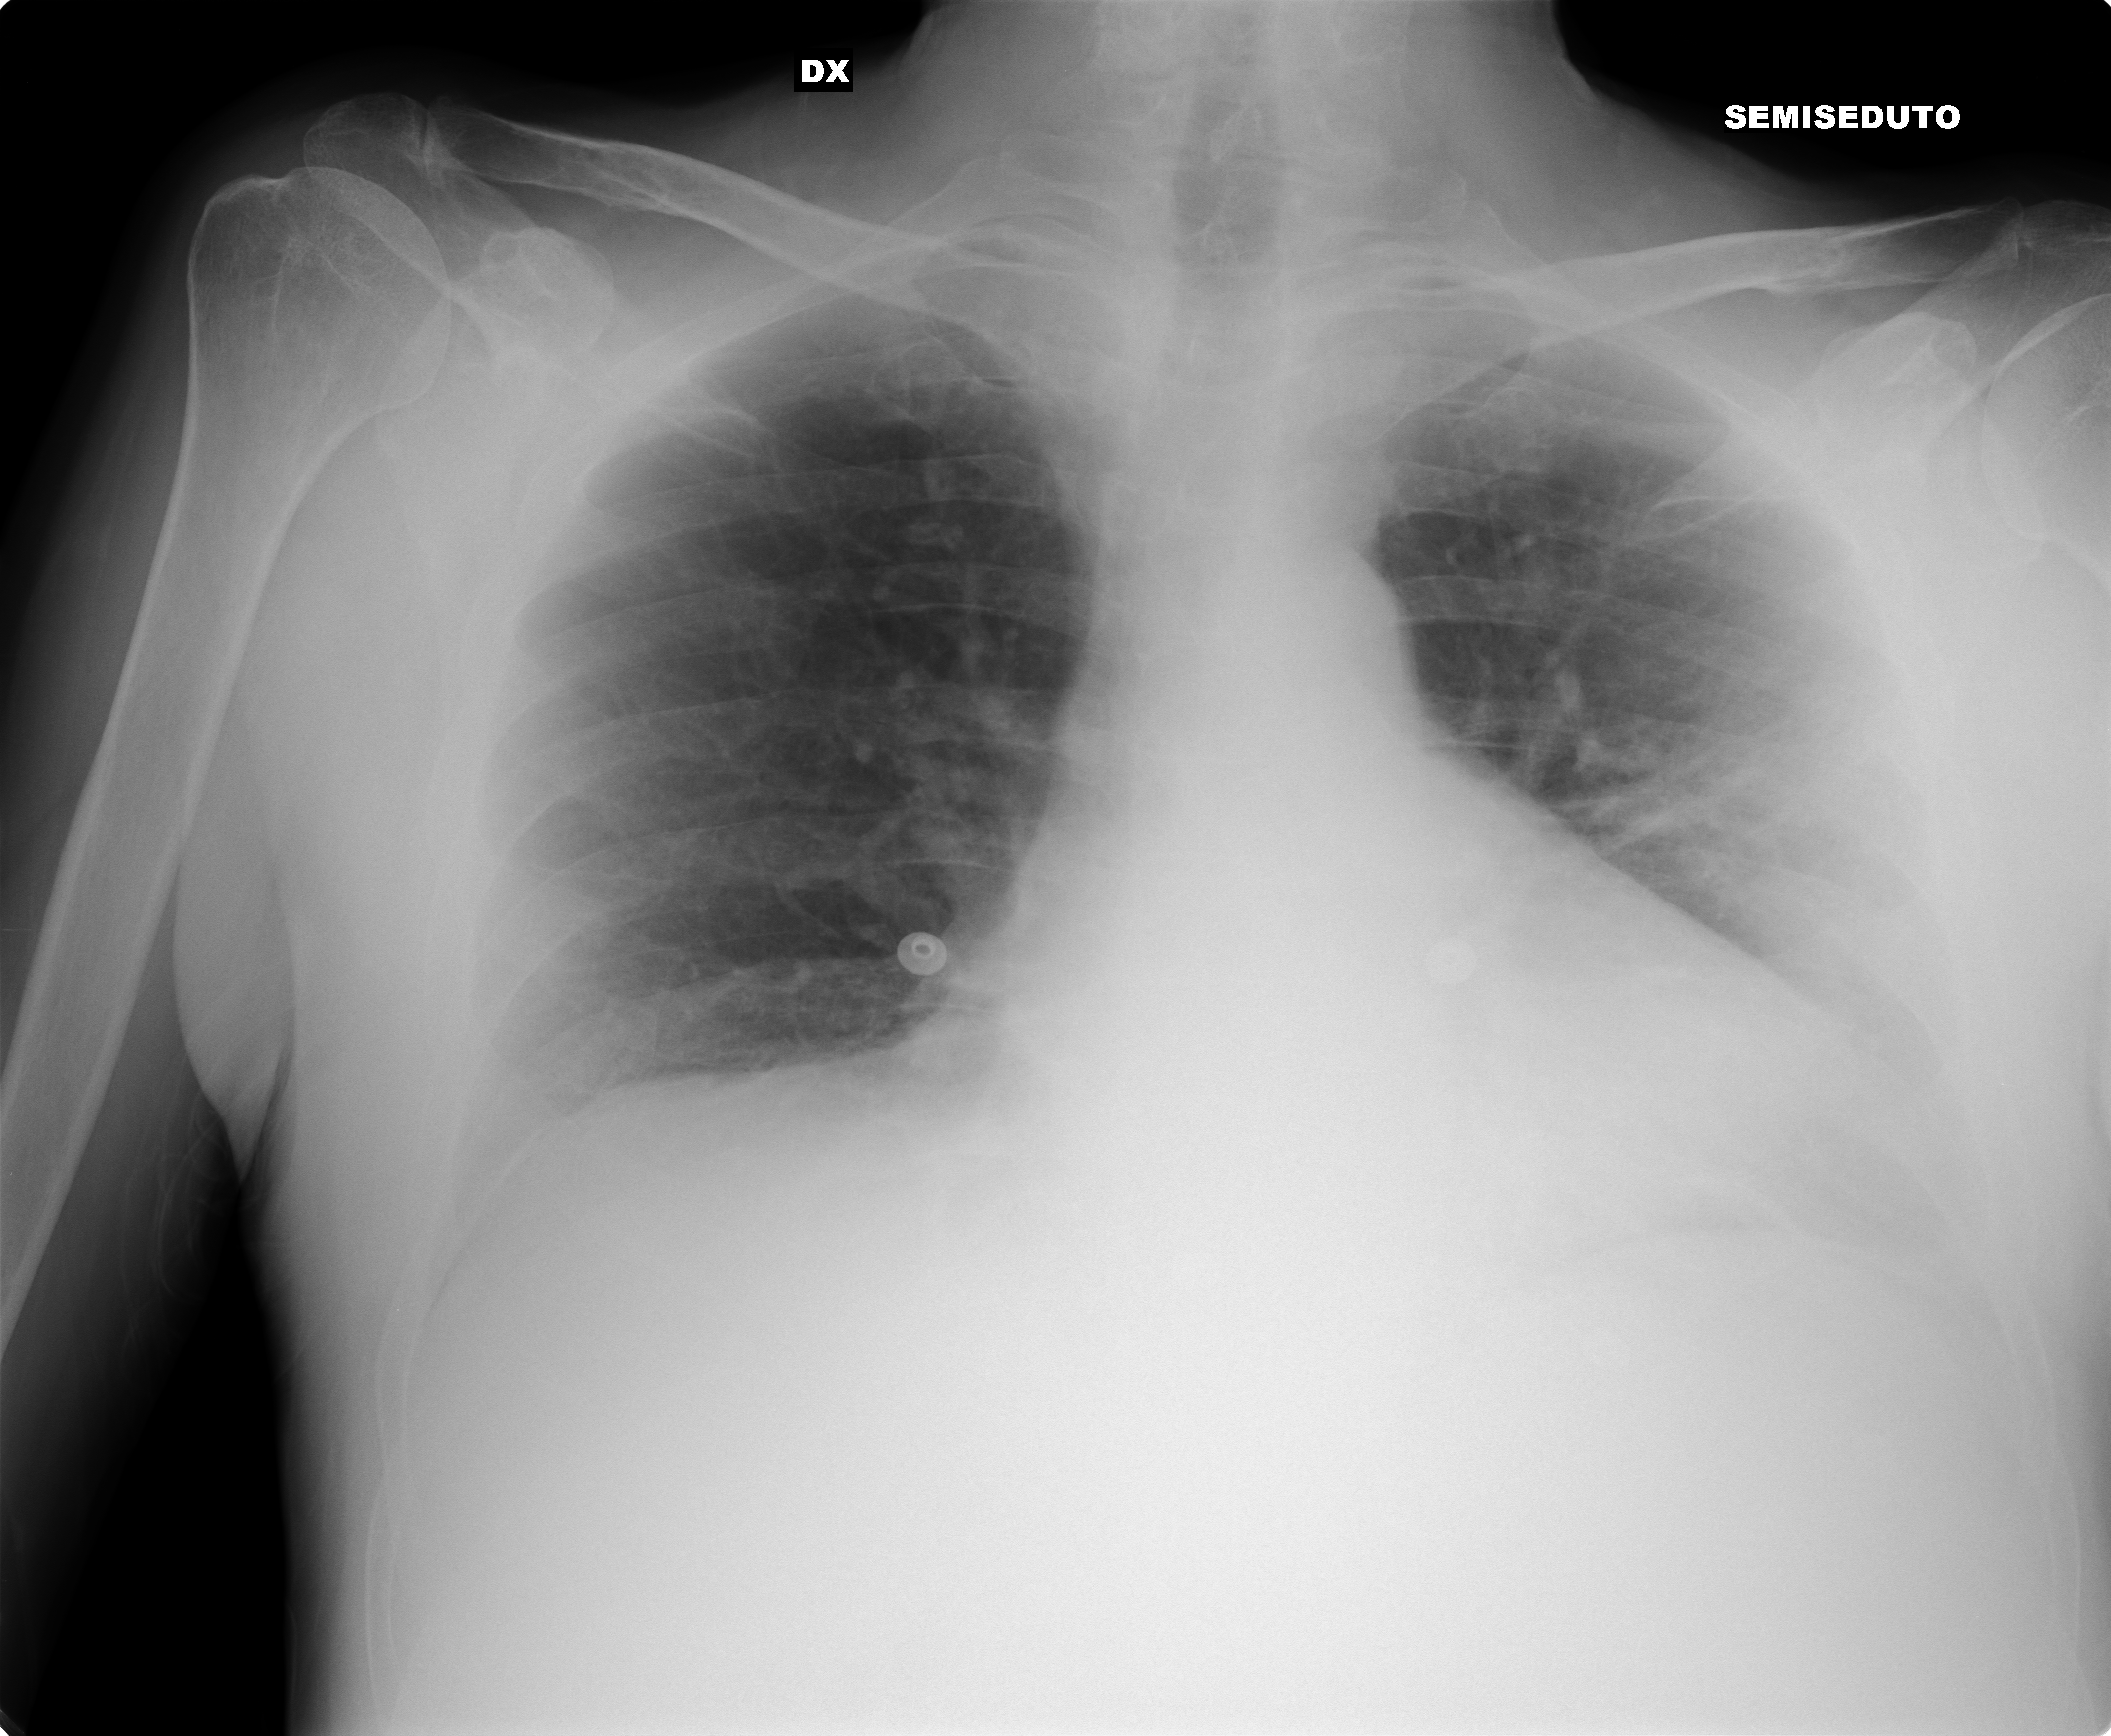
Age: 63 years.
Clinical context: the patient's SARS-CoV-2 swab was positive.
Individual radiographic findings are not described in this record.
{"exam": "chest radiograph", "sex": "male", "radiologist_review": "abnormal (finding recorded)"}